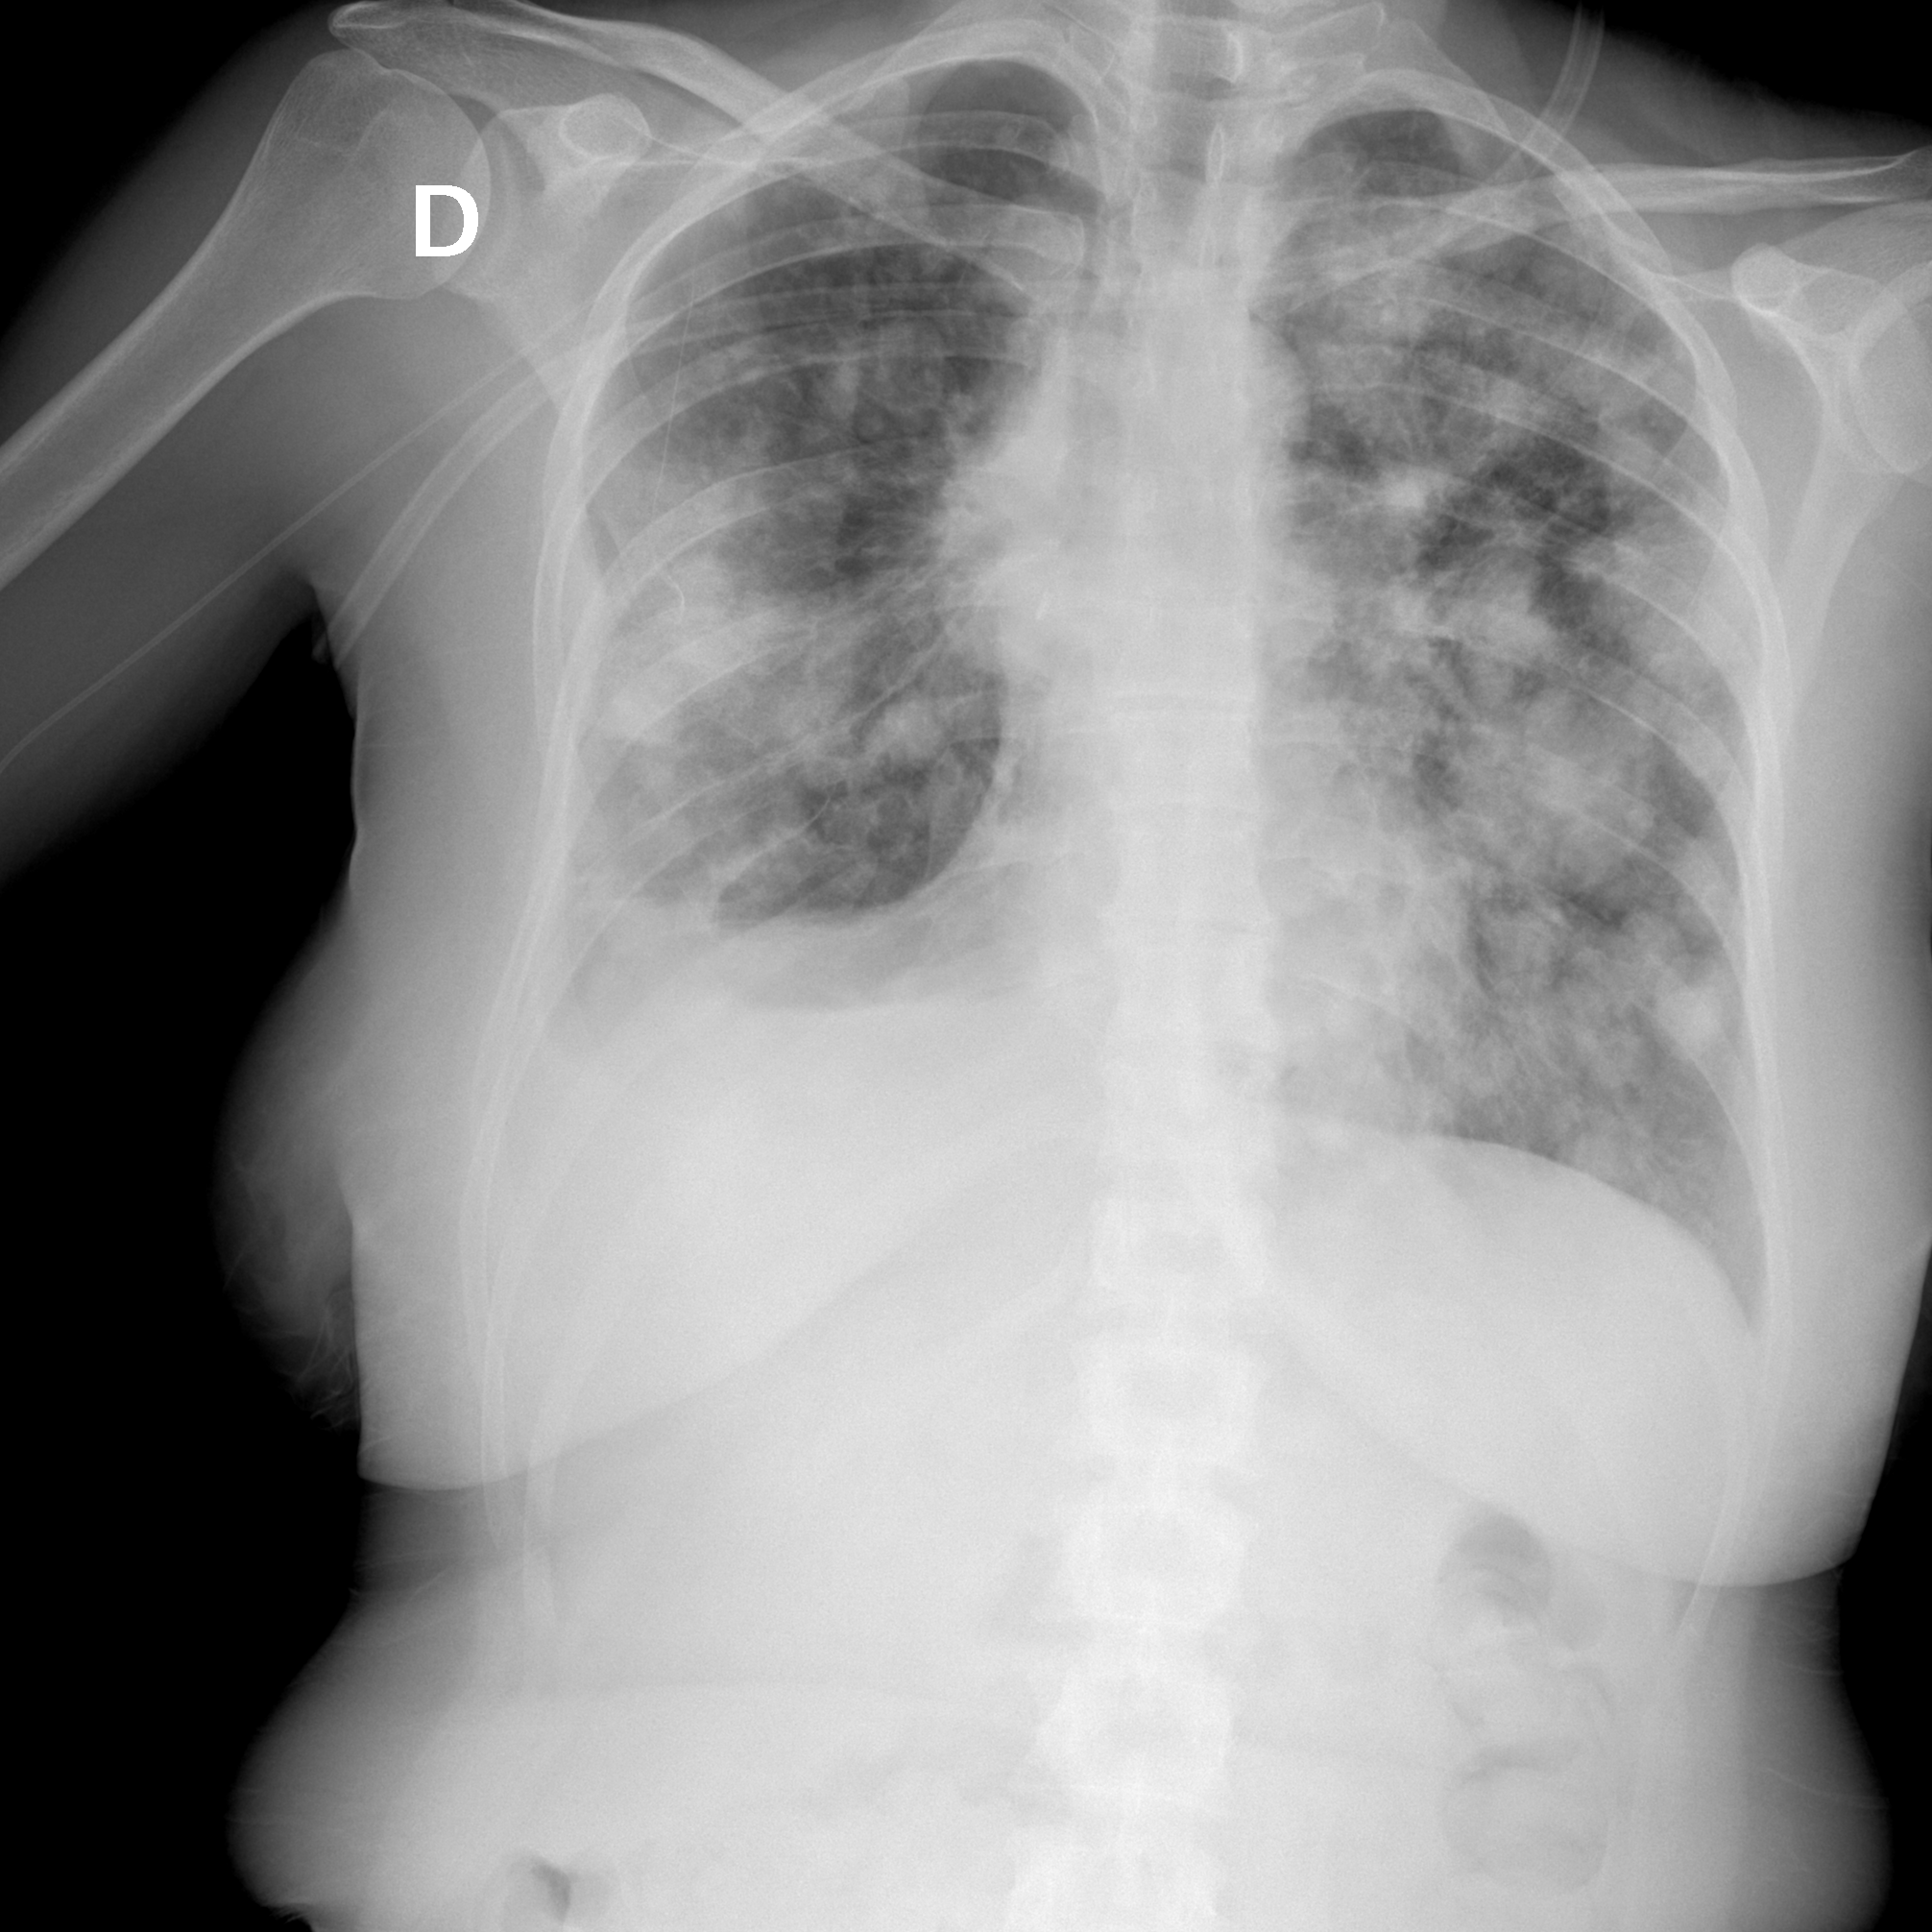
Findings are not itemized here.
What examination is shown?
Chest X-ray, AP (anteroposterior) projection.
The nasopharyngeal swab was positive for SARS-CoV-2.